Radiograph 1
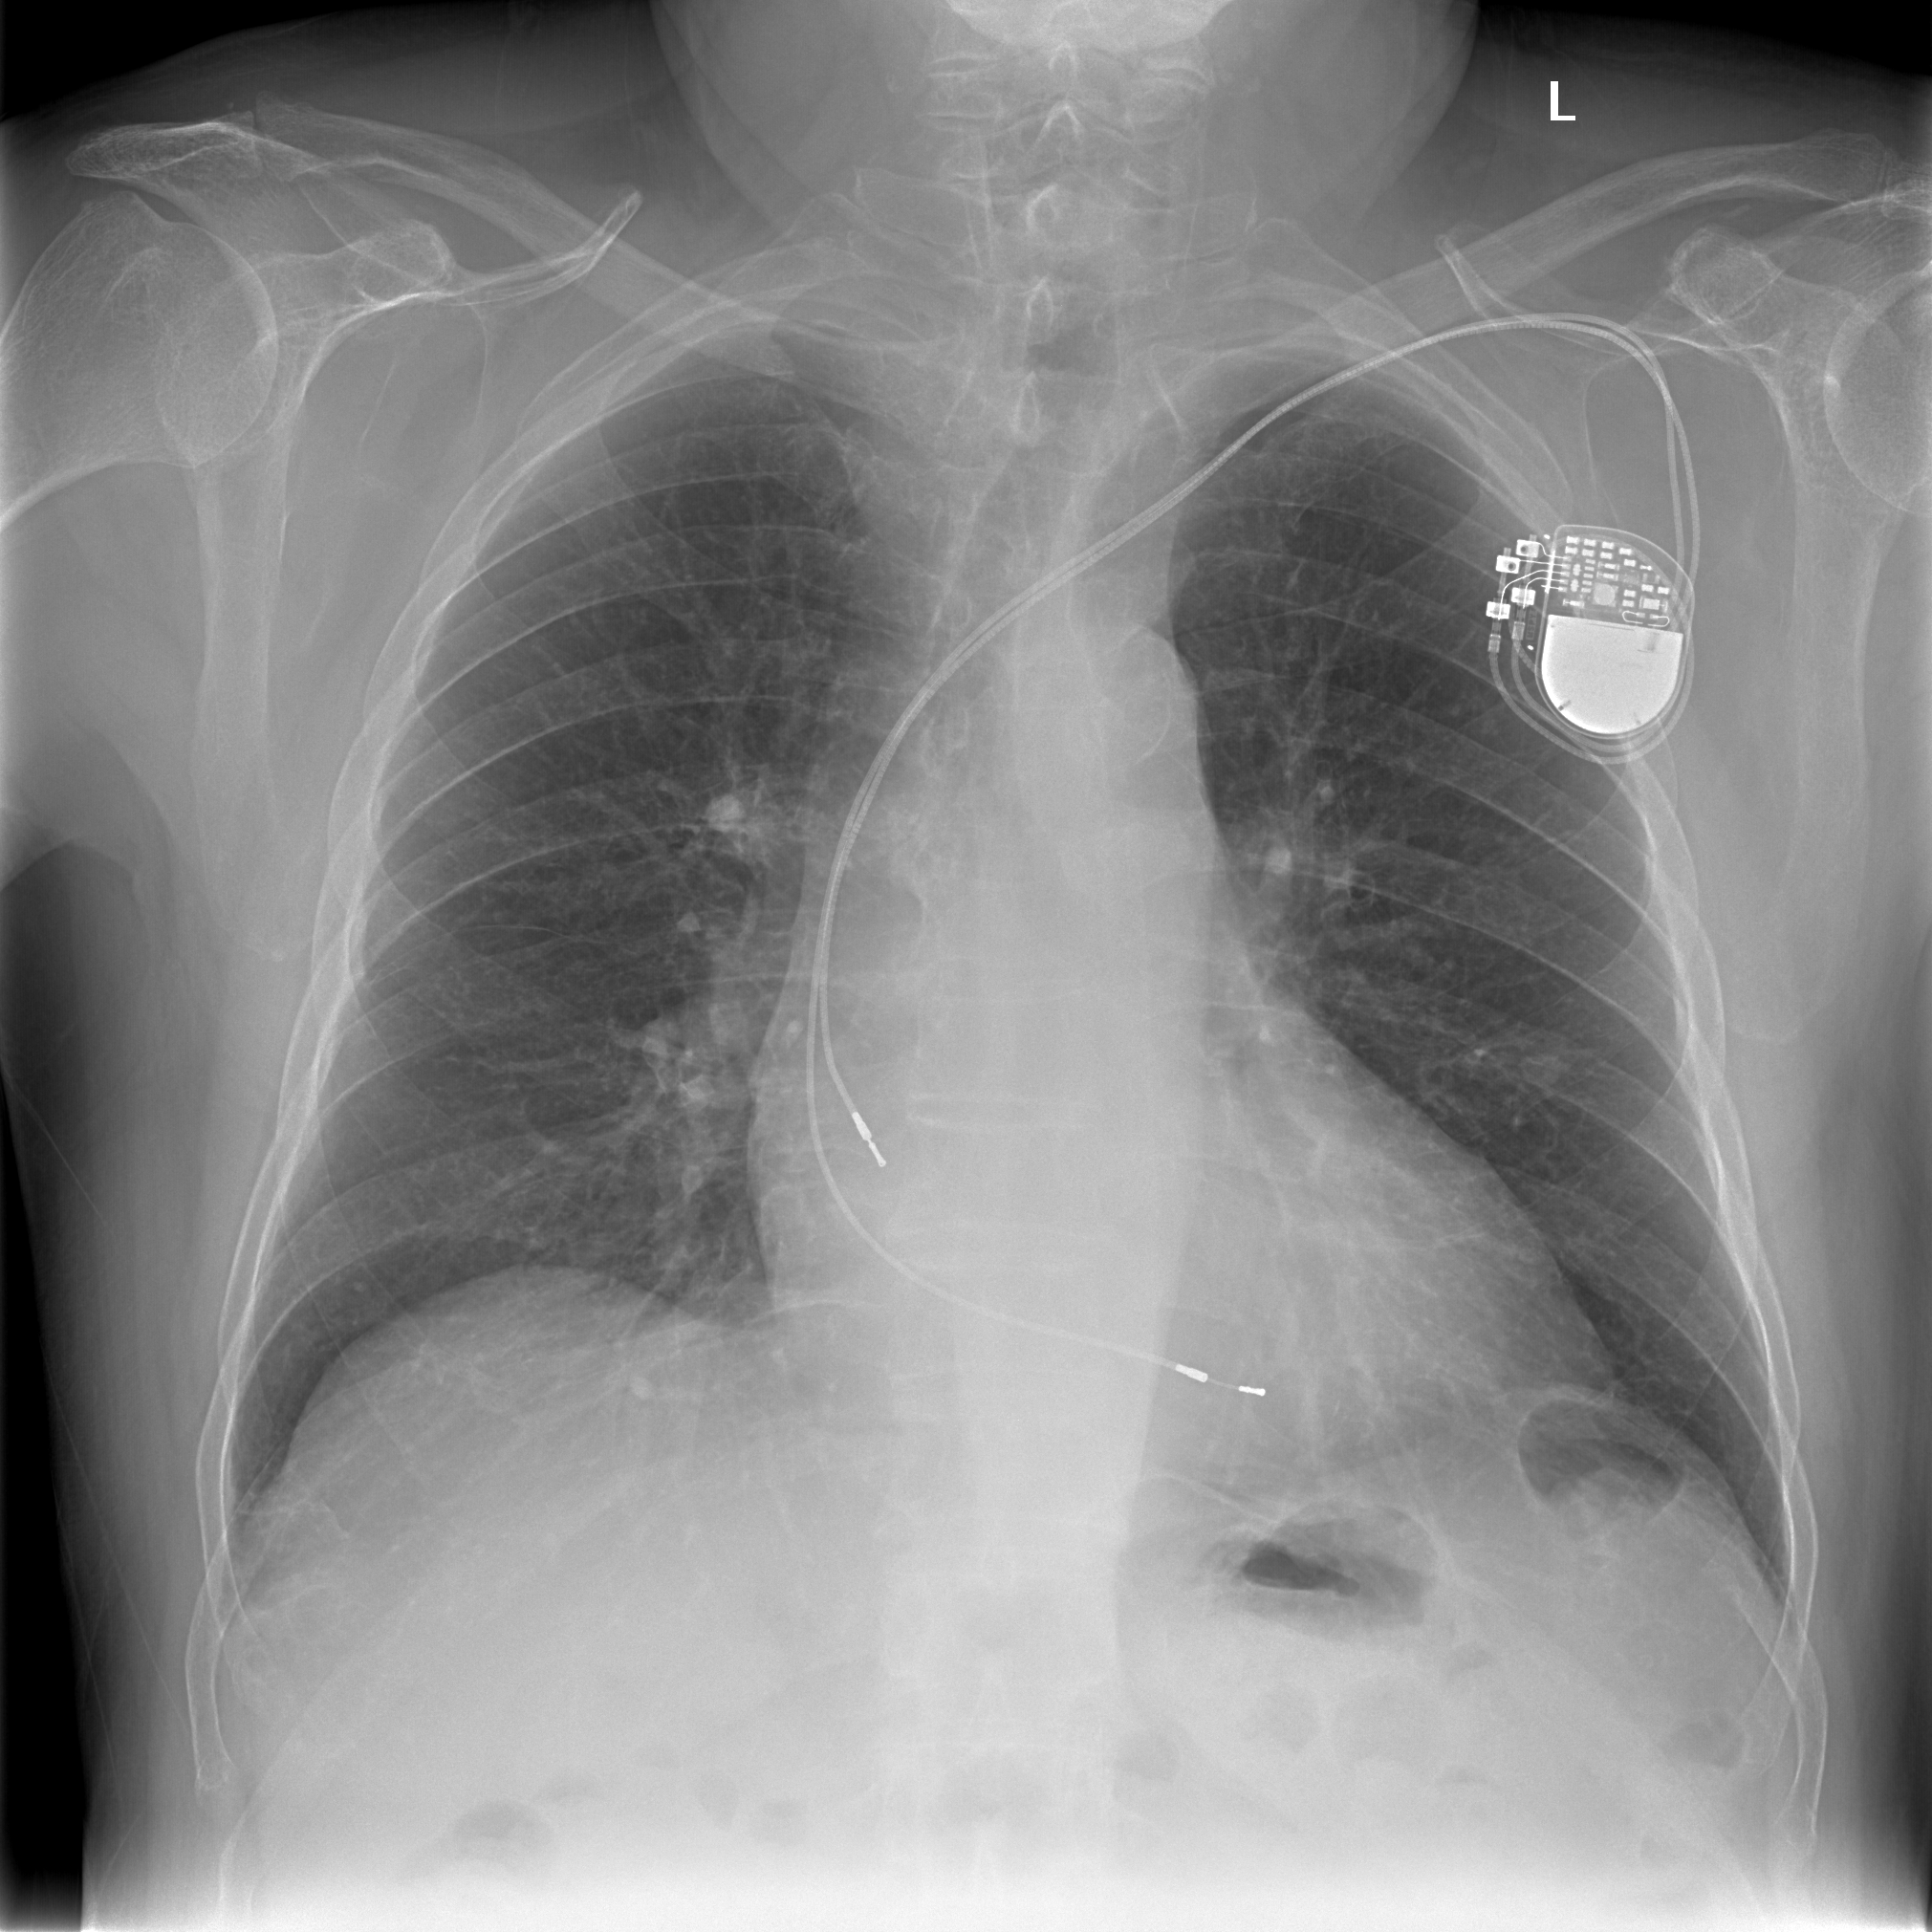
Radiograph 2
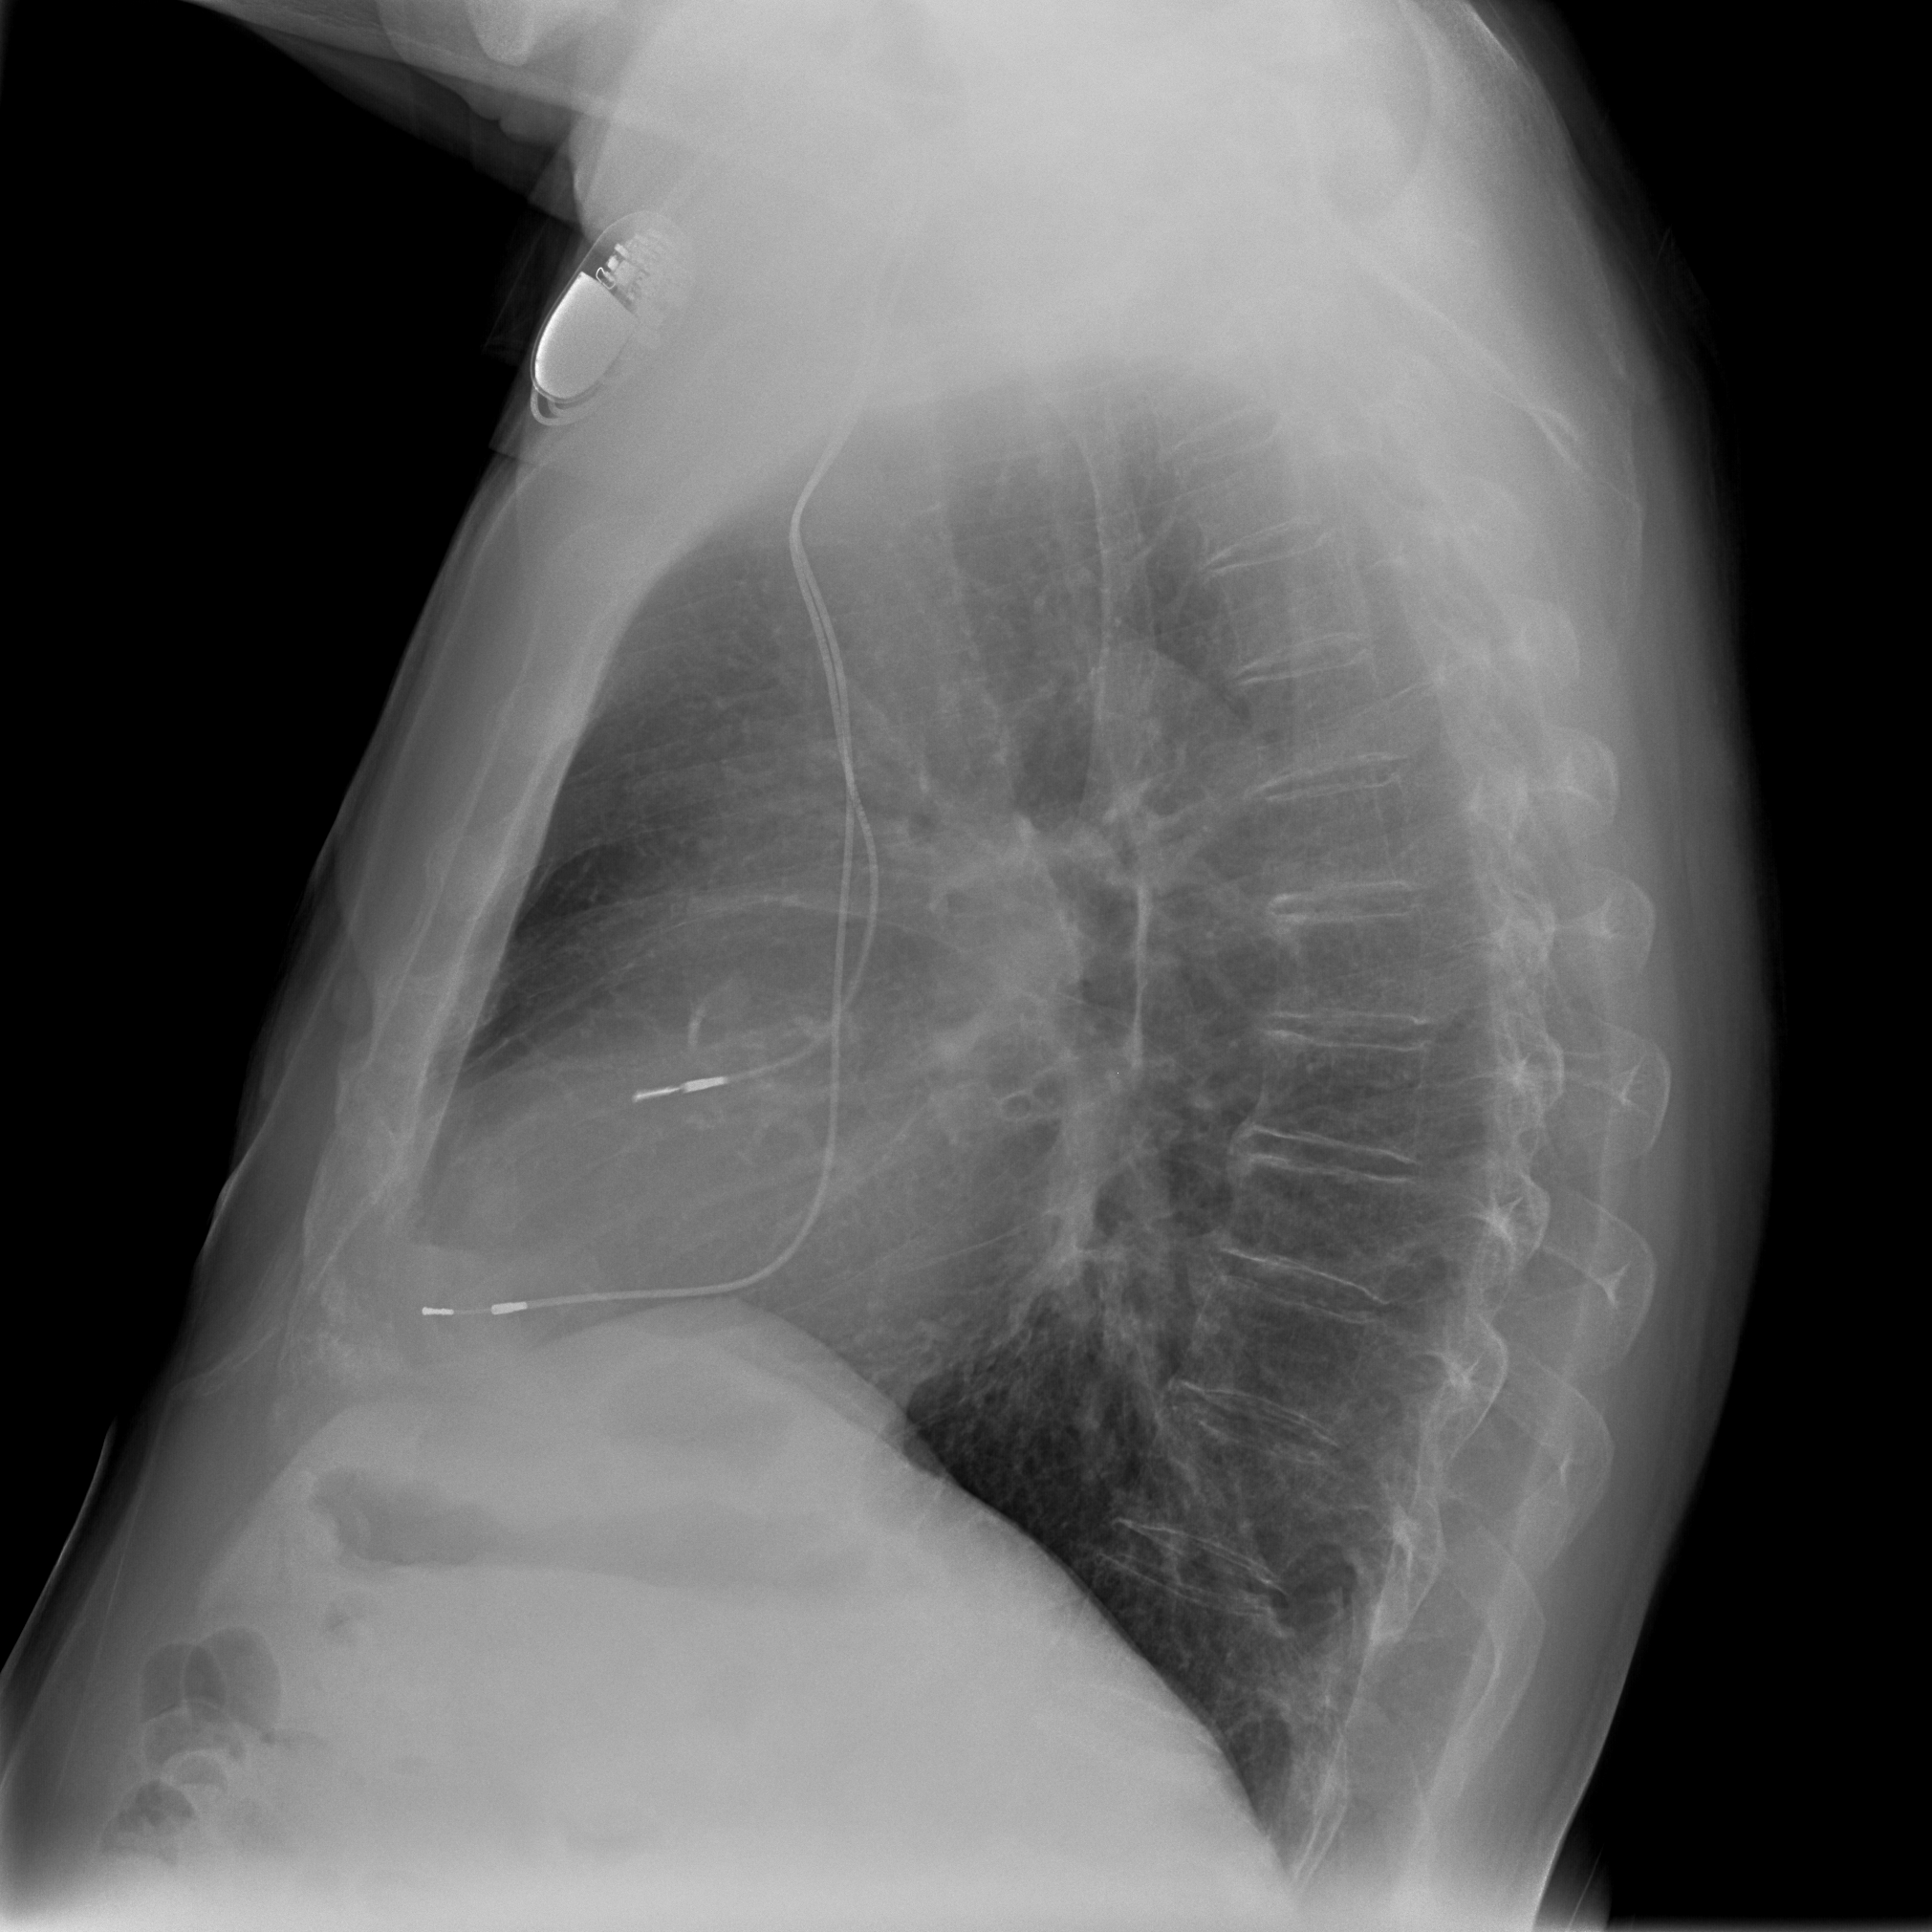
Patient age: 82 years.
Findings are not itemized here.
{
  "exam": "chest X-ray",
  "projection": "lateral (Radiograph 2)",
  "sex": "male",
  "covid19_swab": "positive (virus detected)",
  "recorded_assessment": "no apparent lung abnormality"
}